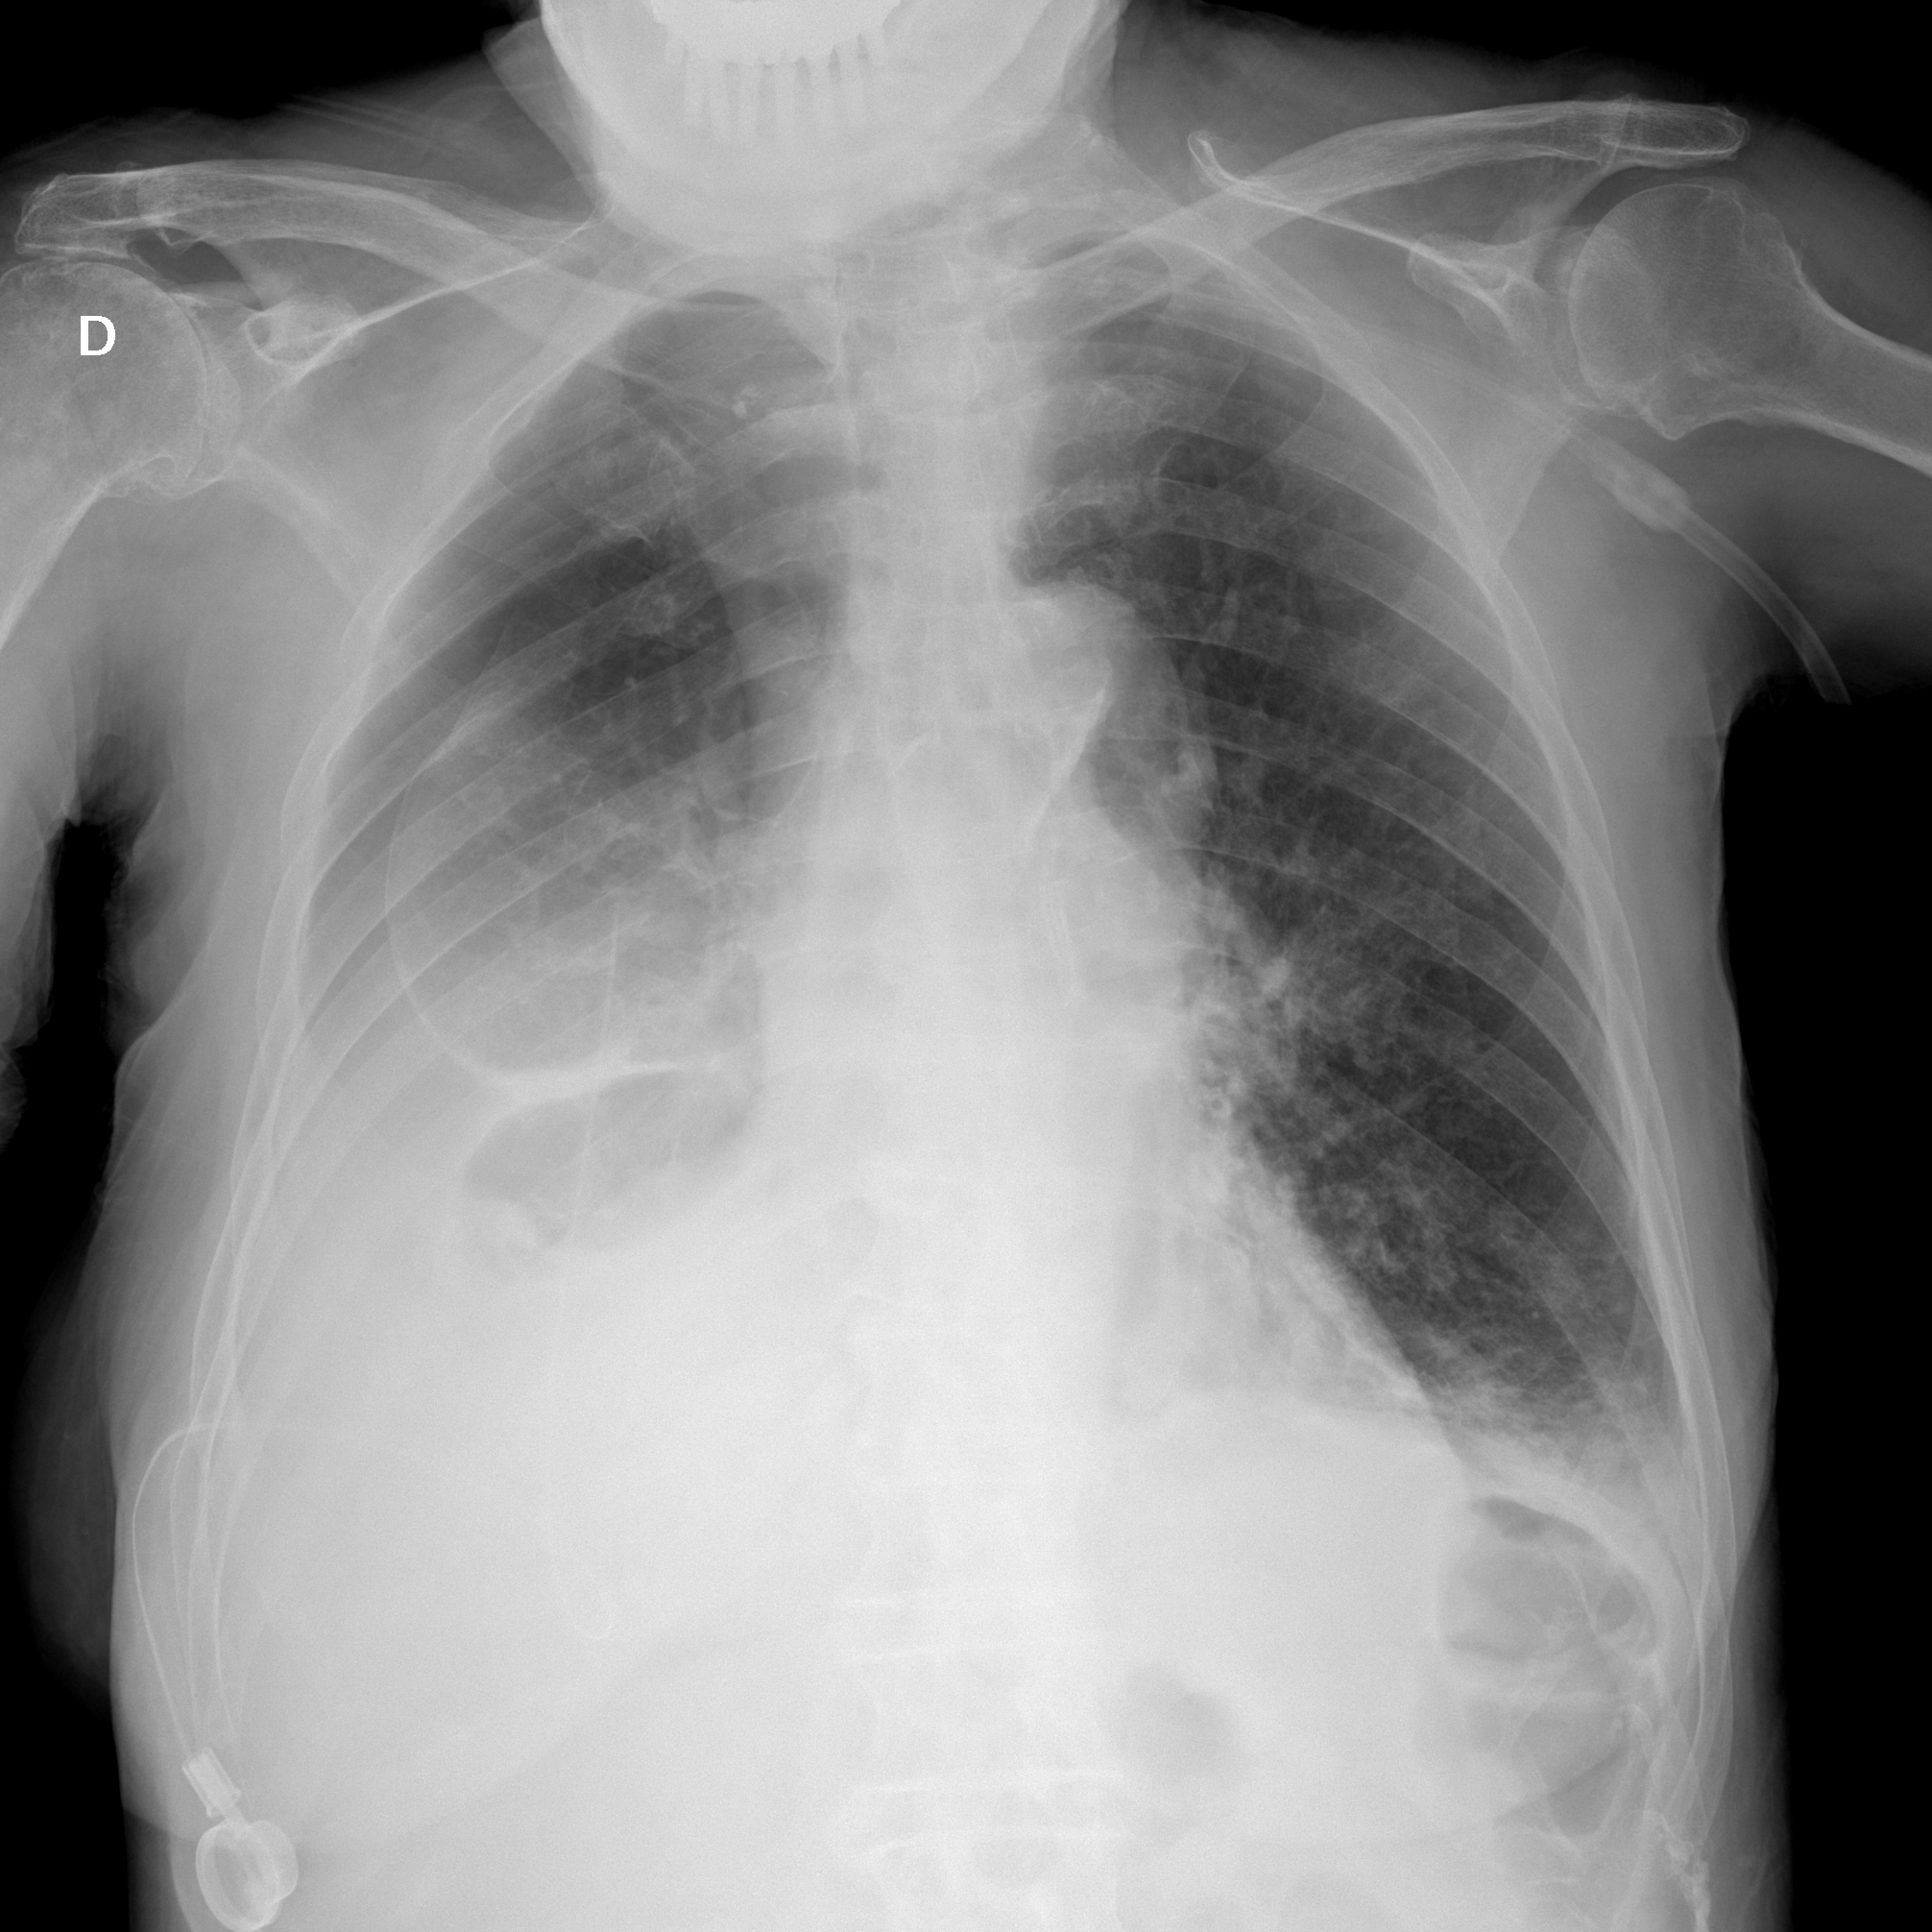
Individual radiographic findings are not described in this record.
{"study": "chest X-ray", "view": "anteroposterior (AP)", "sars_cov_2_swab": "negative (virus not detected)", "finding_label": "abnormal (finding recorded)"}